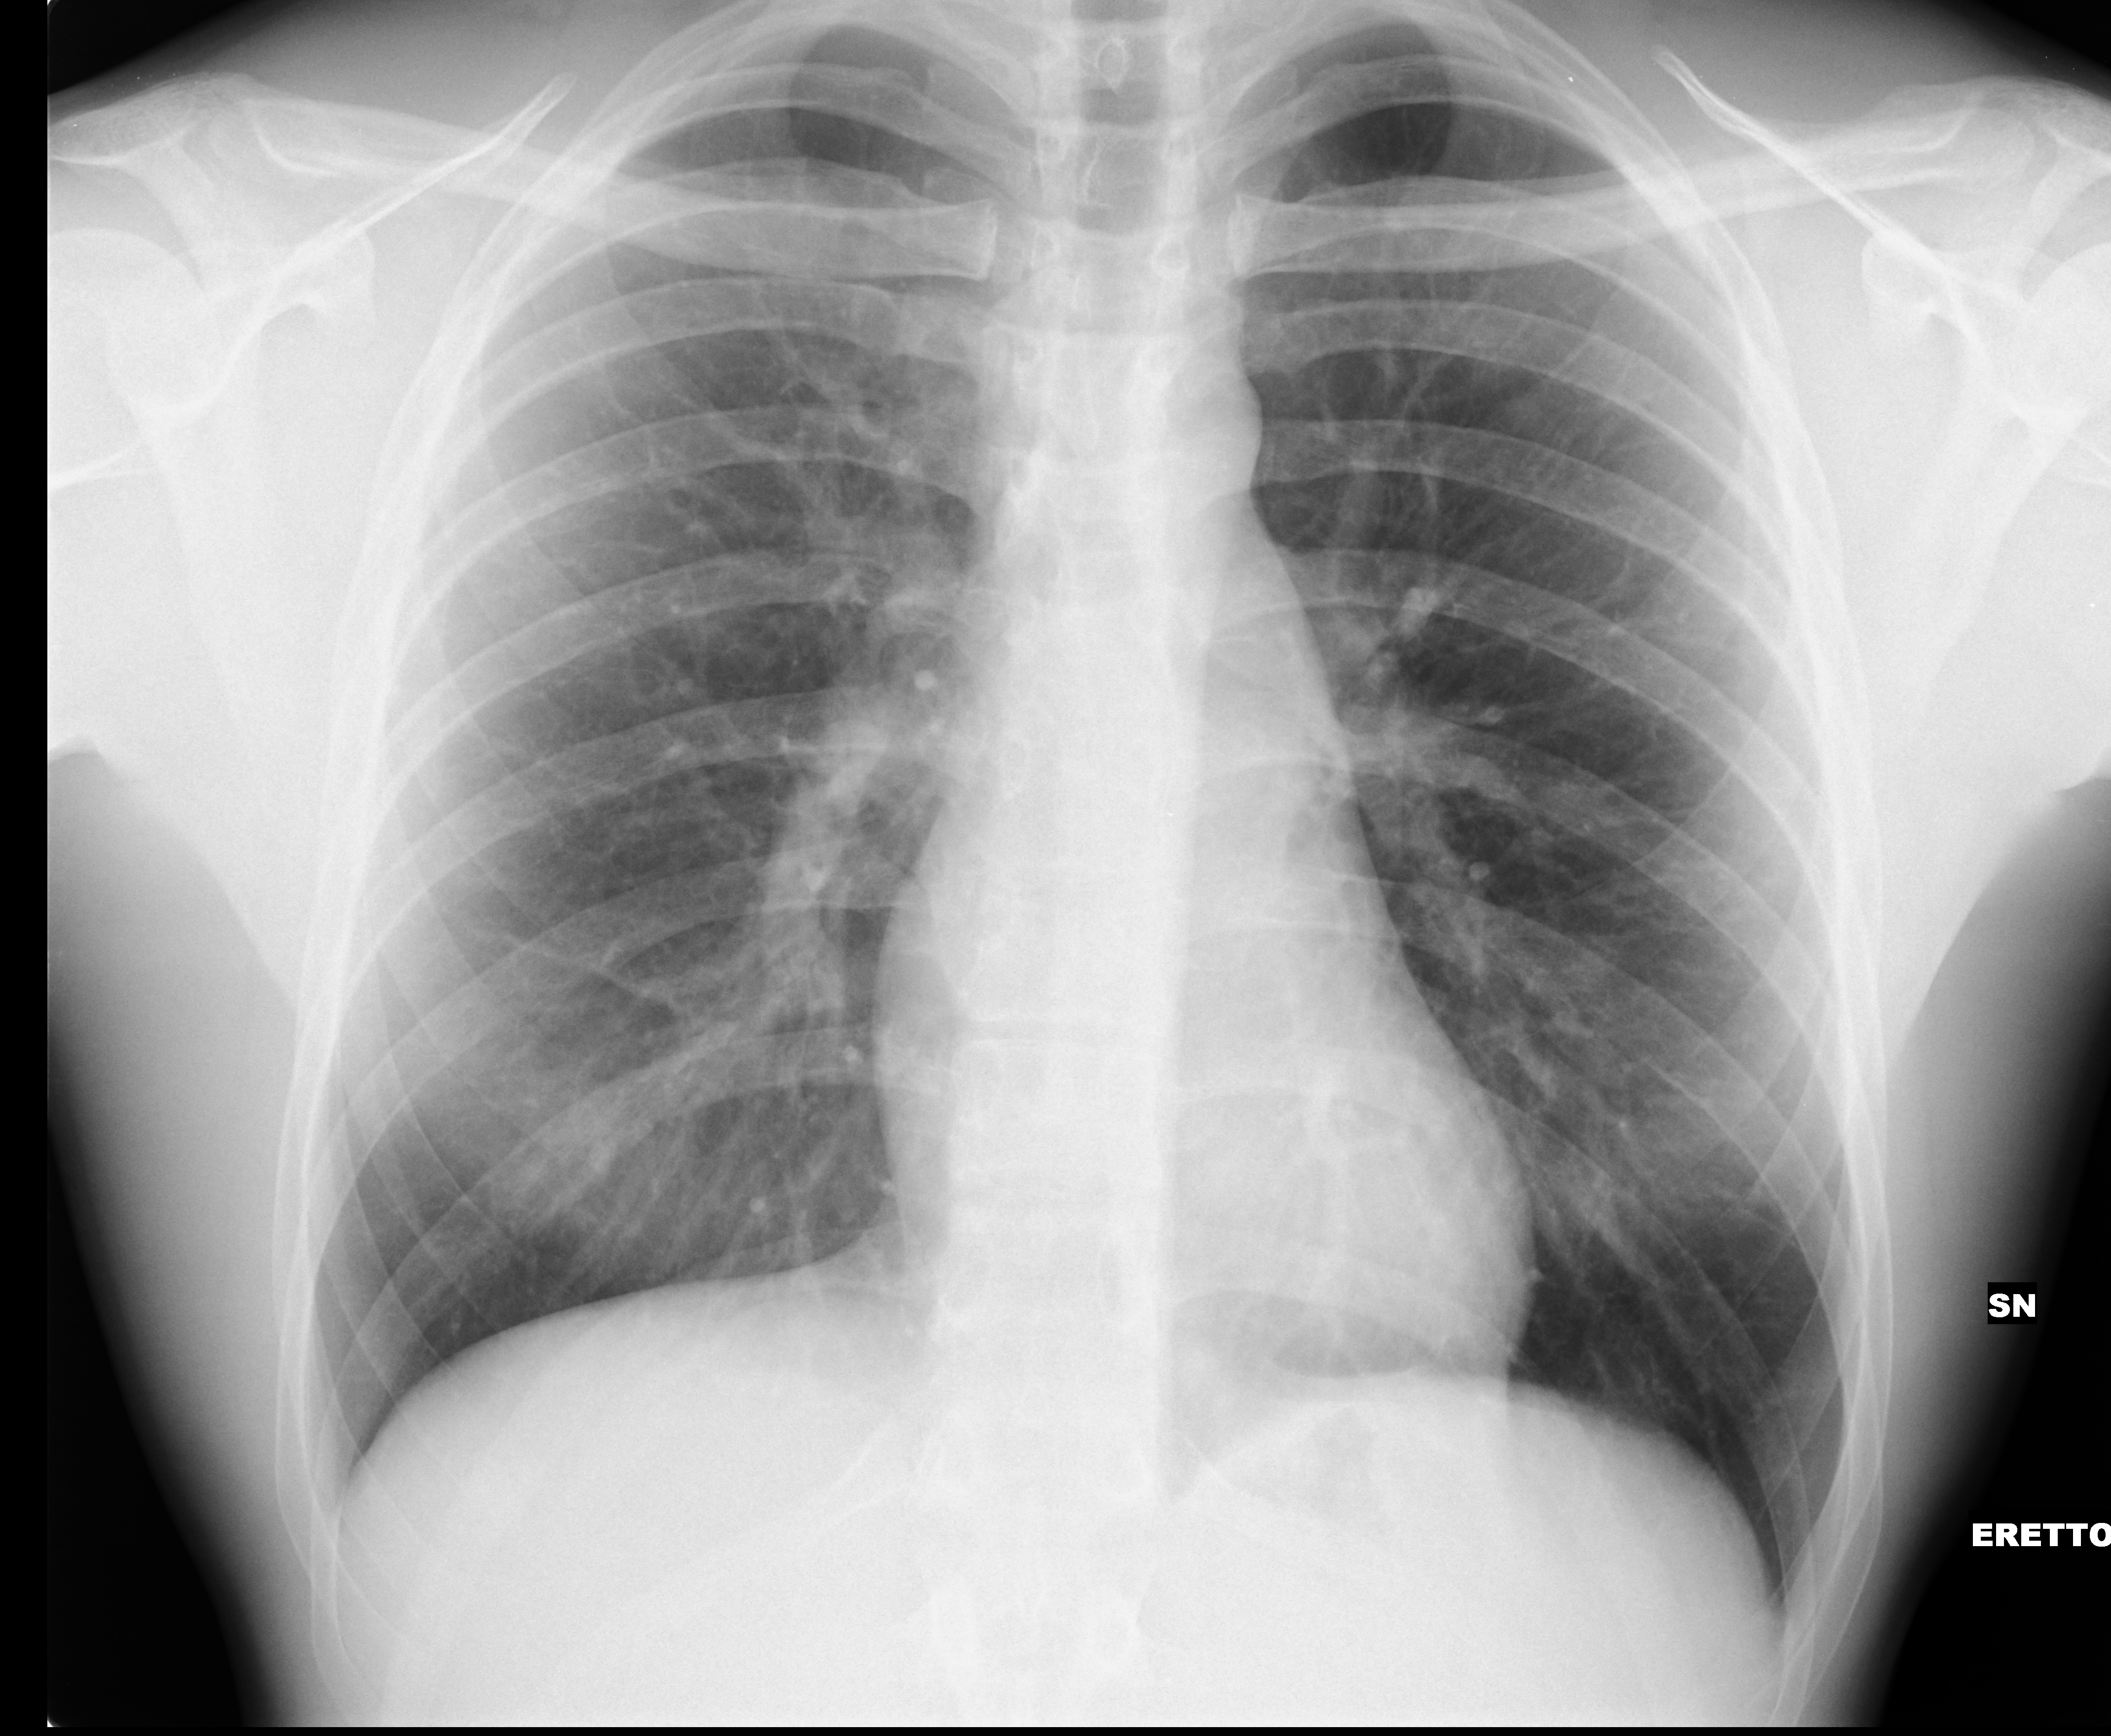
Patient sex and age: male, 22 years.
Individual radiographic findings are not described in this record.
Radiograph of the thorax.
A nasopharyngeal swab confirmed SARS-CoV-2 infection in this patient.
Radiologists recorded an abnormal finding.